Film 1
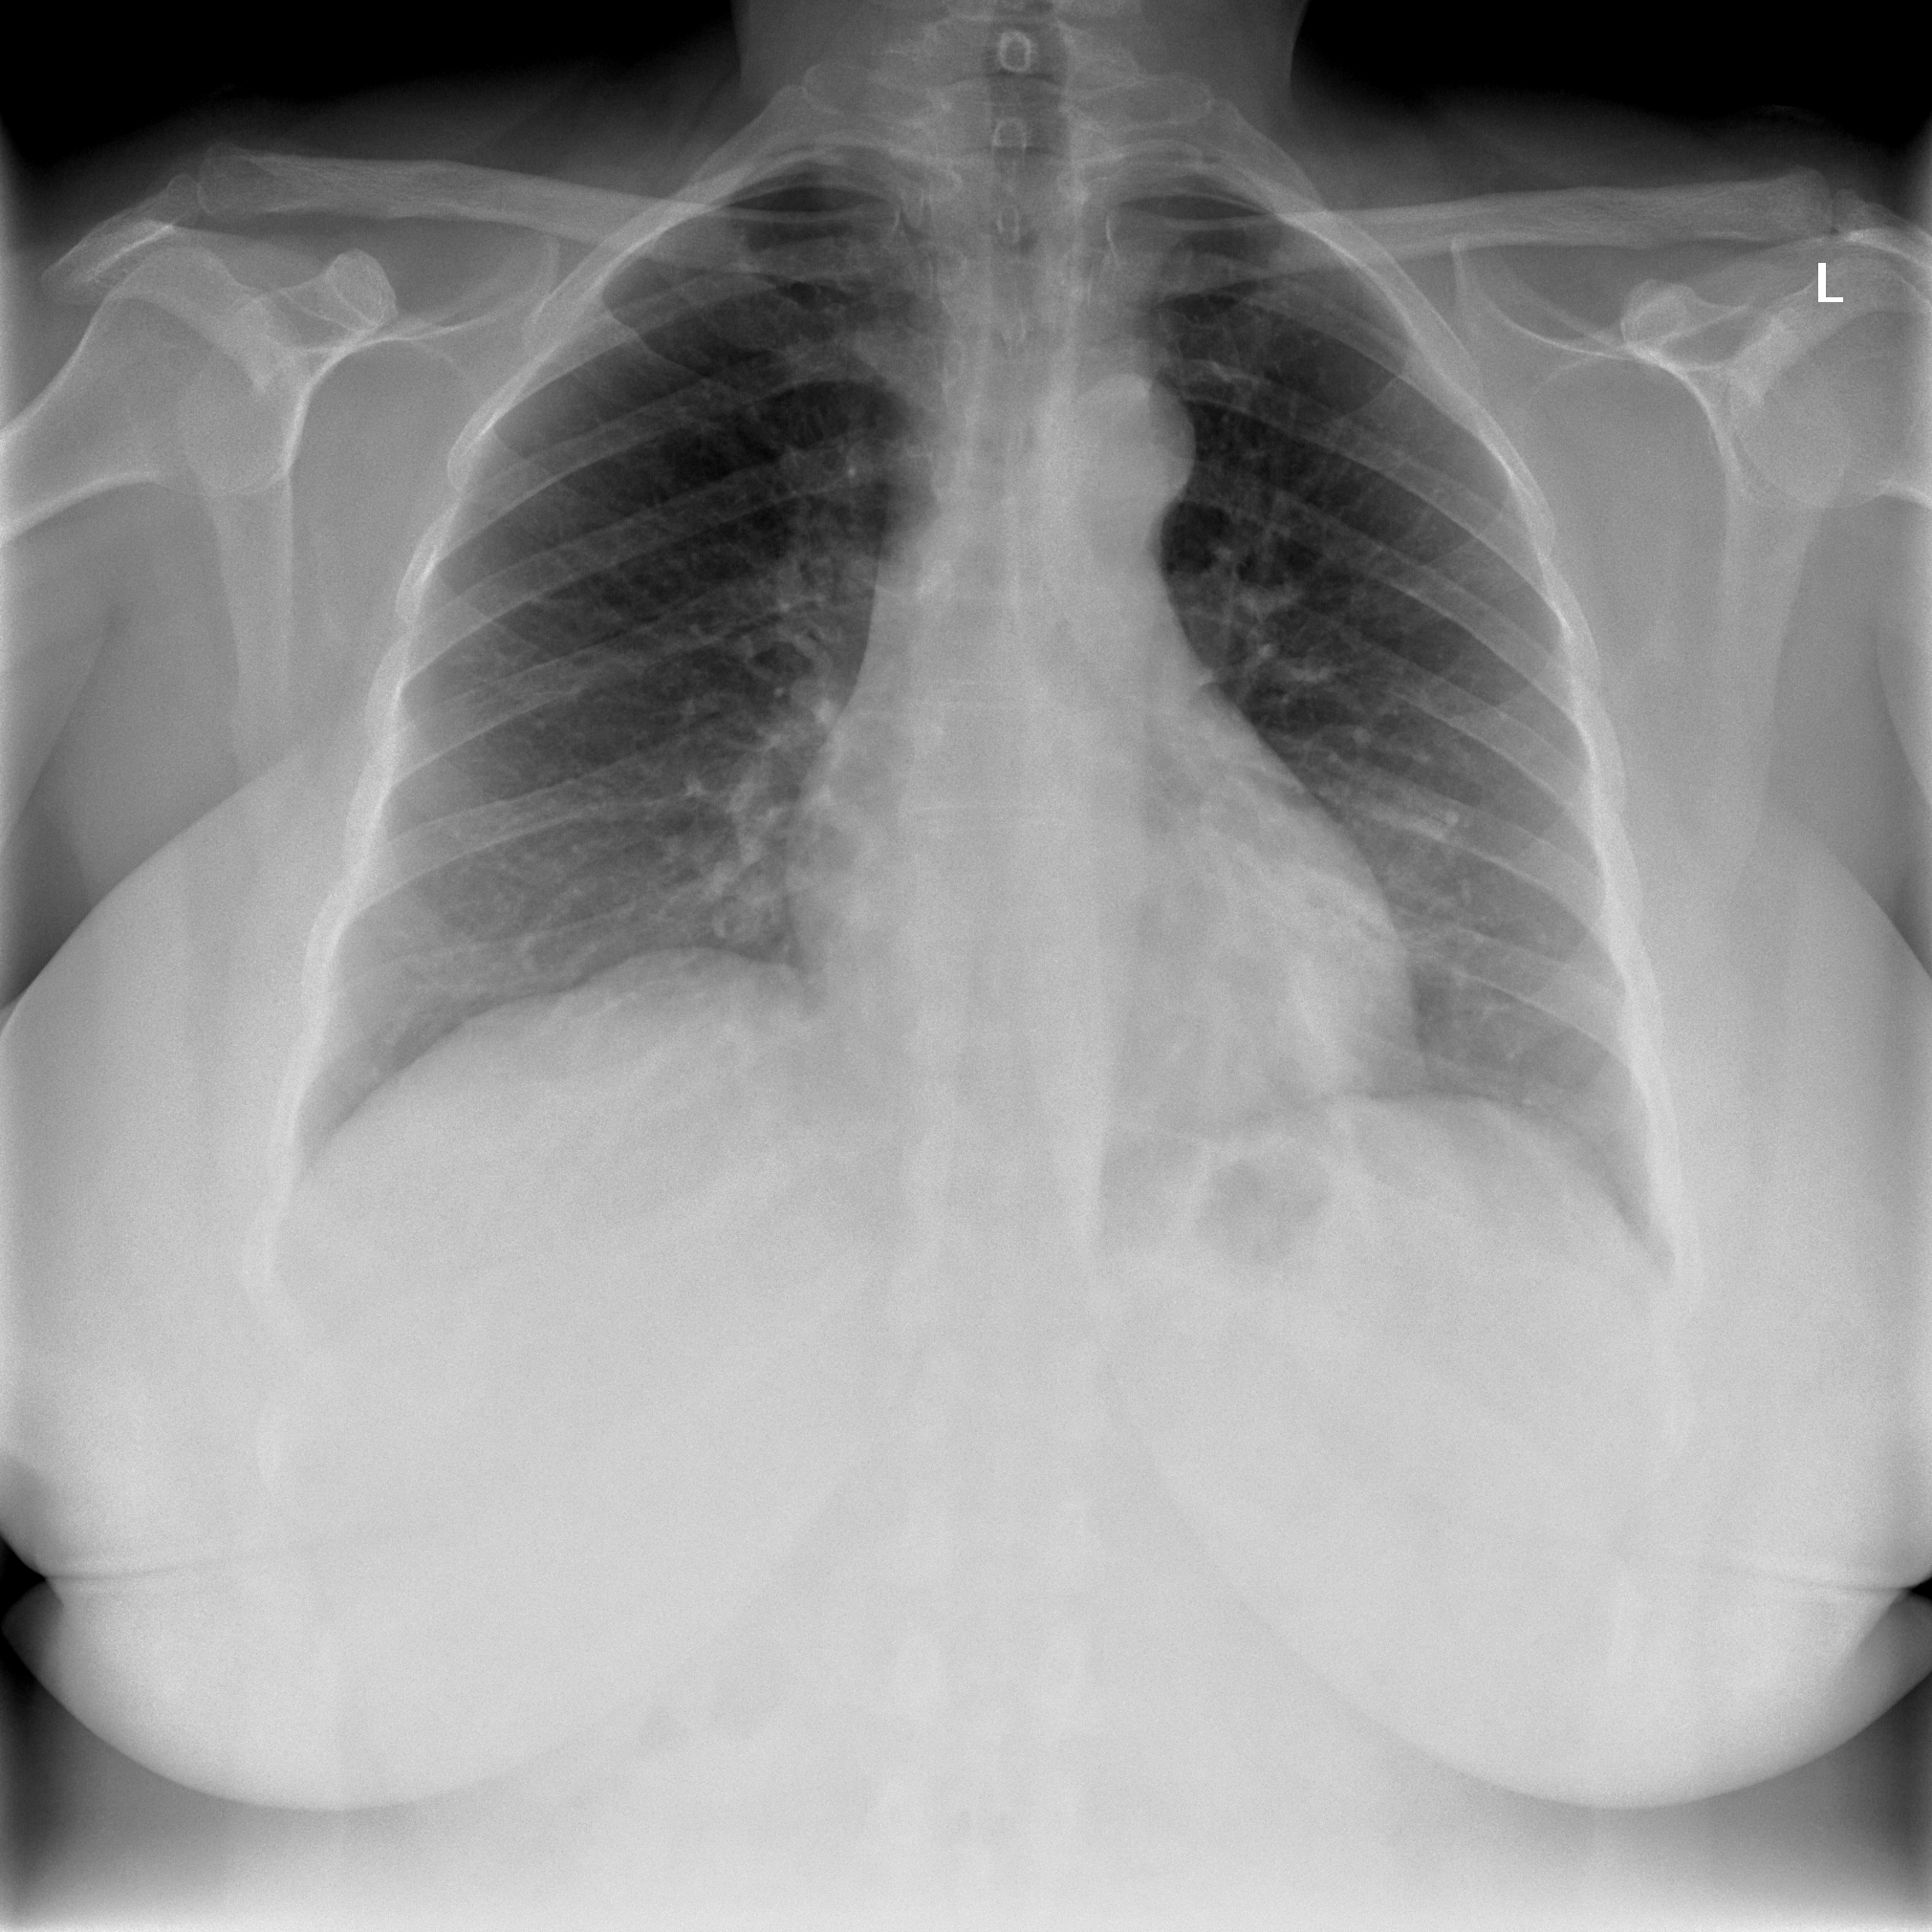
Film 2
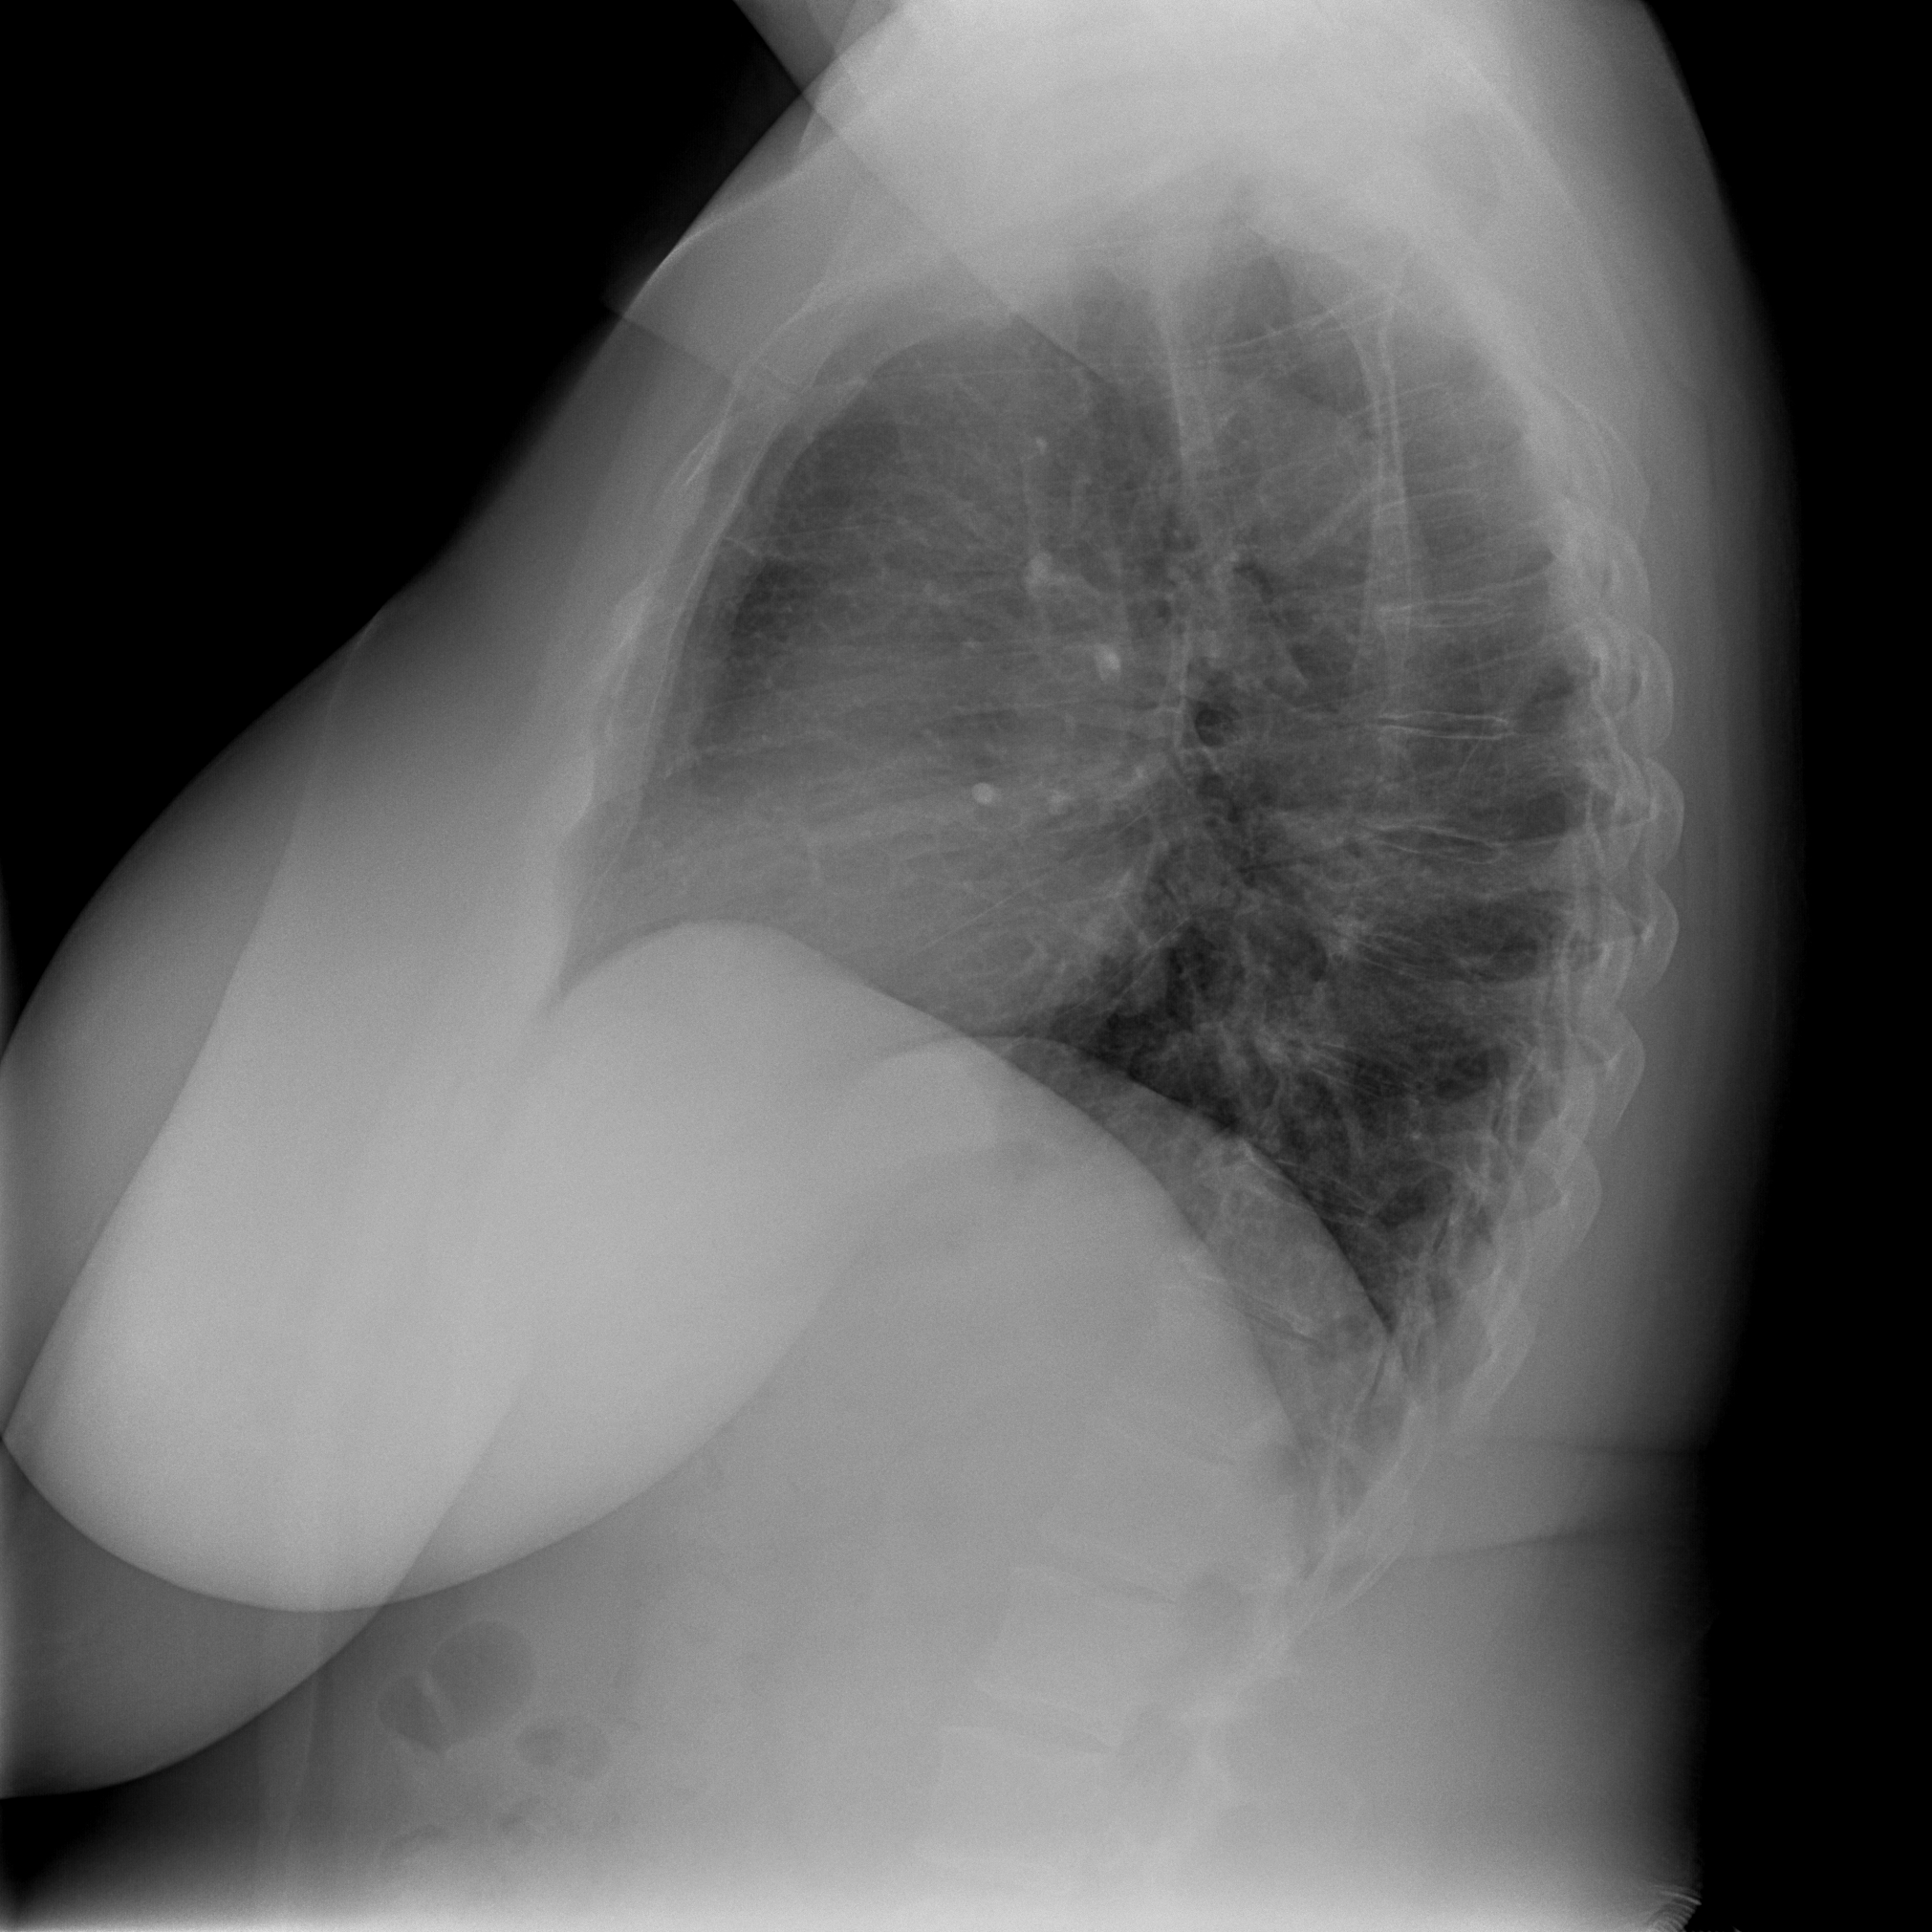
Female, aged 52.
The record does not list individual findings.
Two chest films of the same patient: PA (Film 1), lateral (Film 2).
The patient tested positive for COVID-19 on a nasopharyngeal swab.